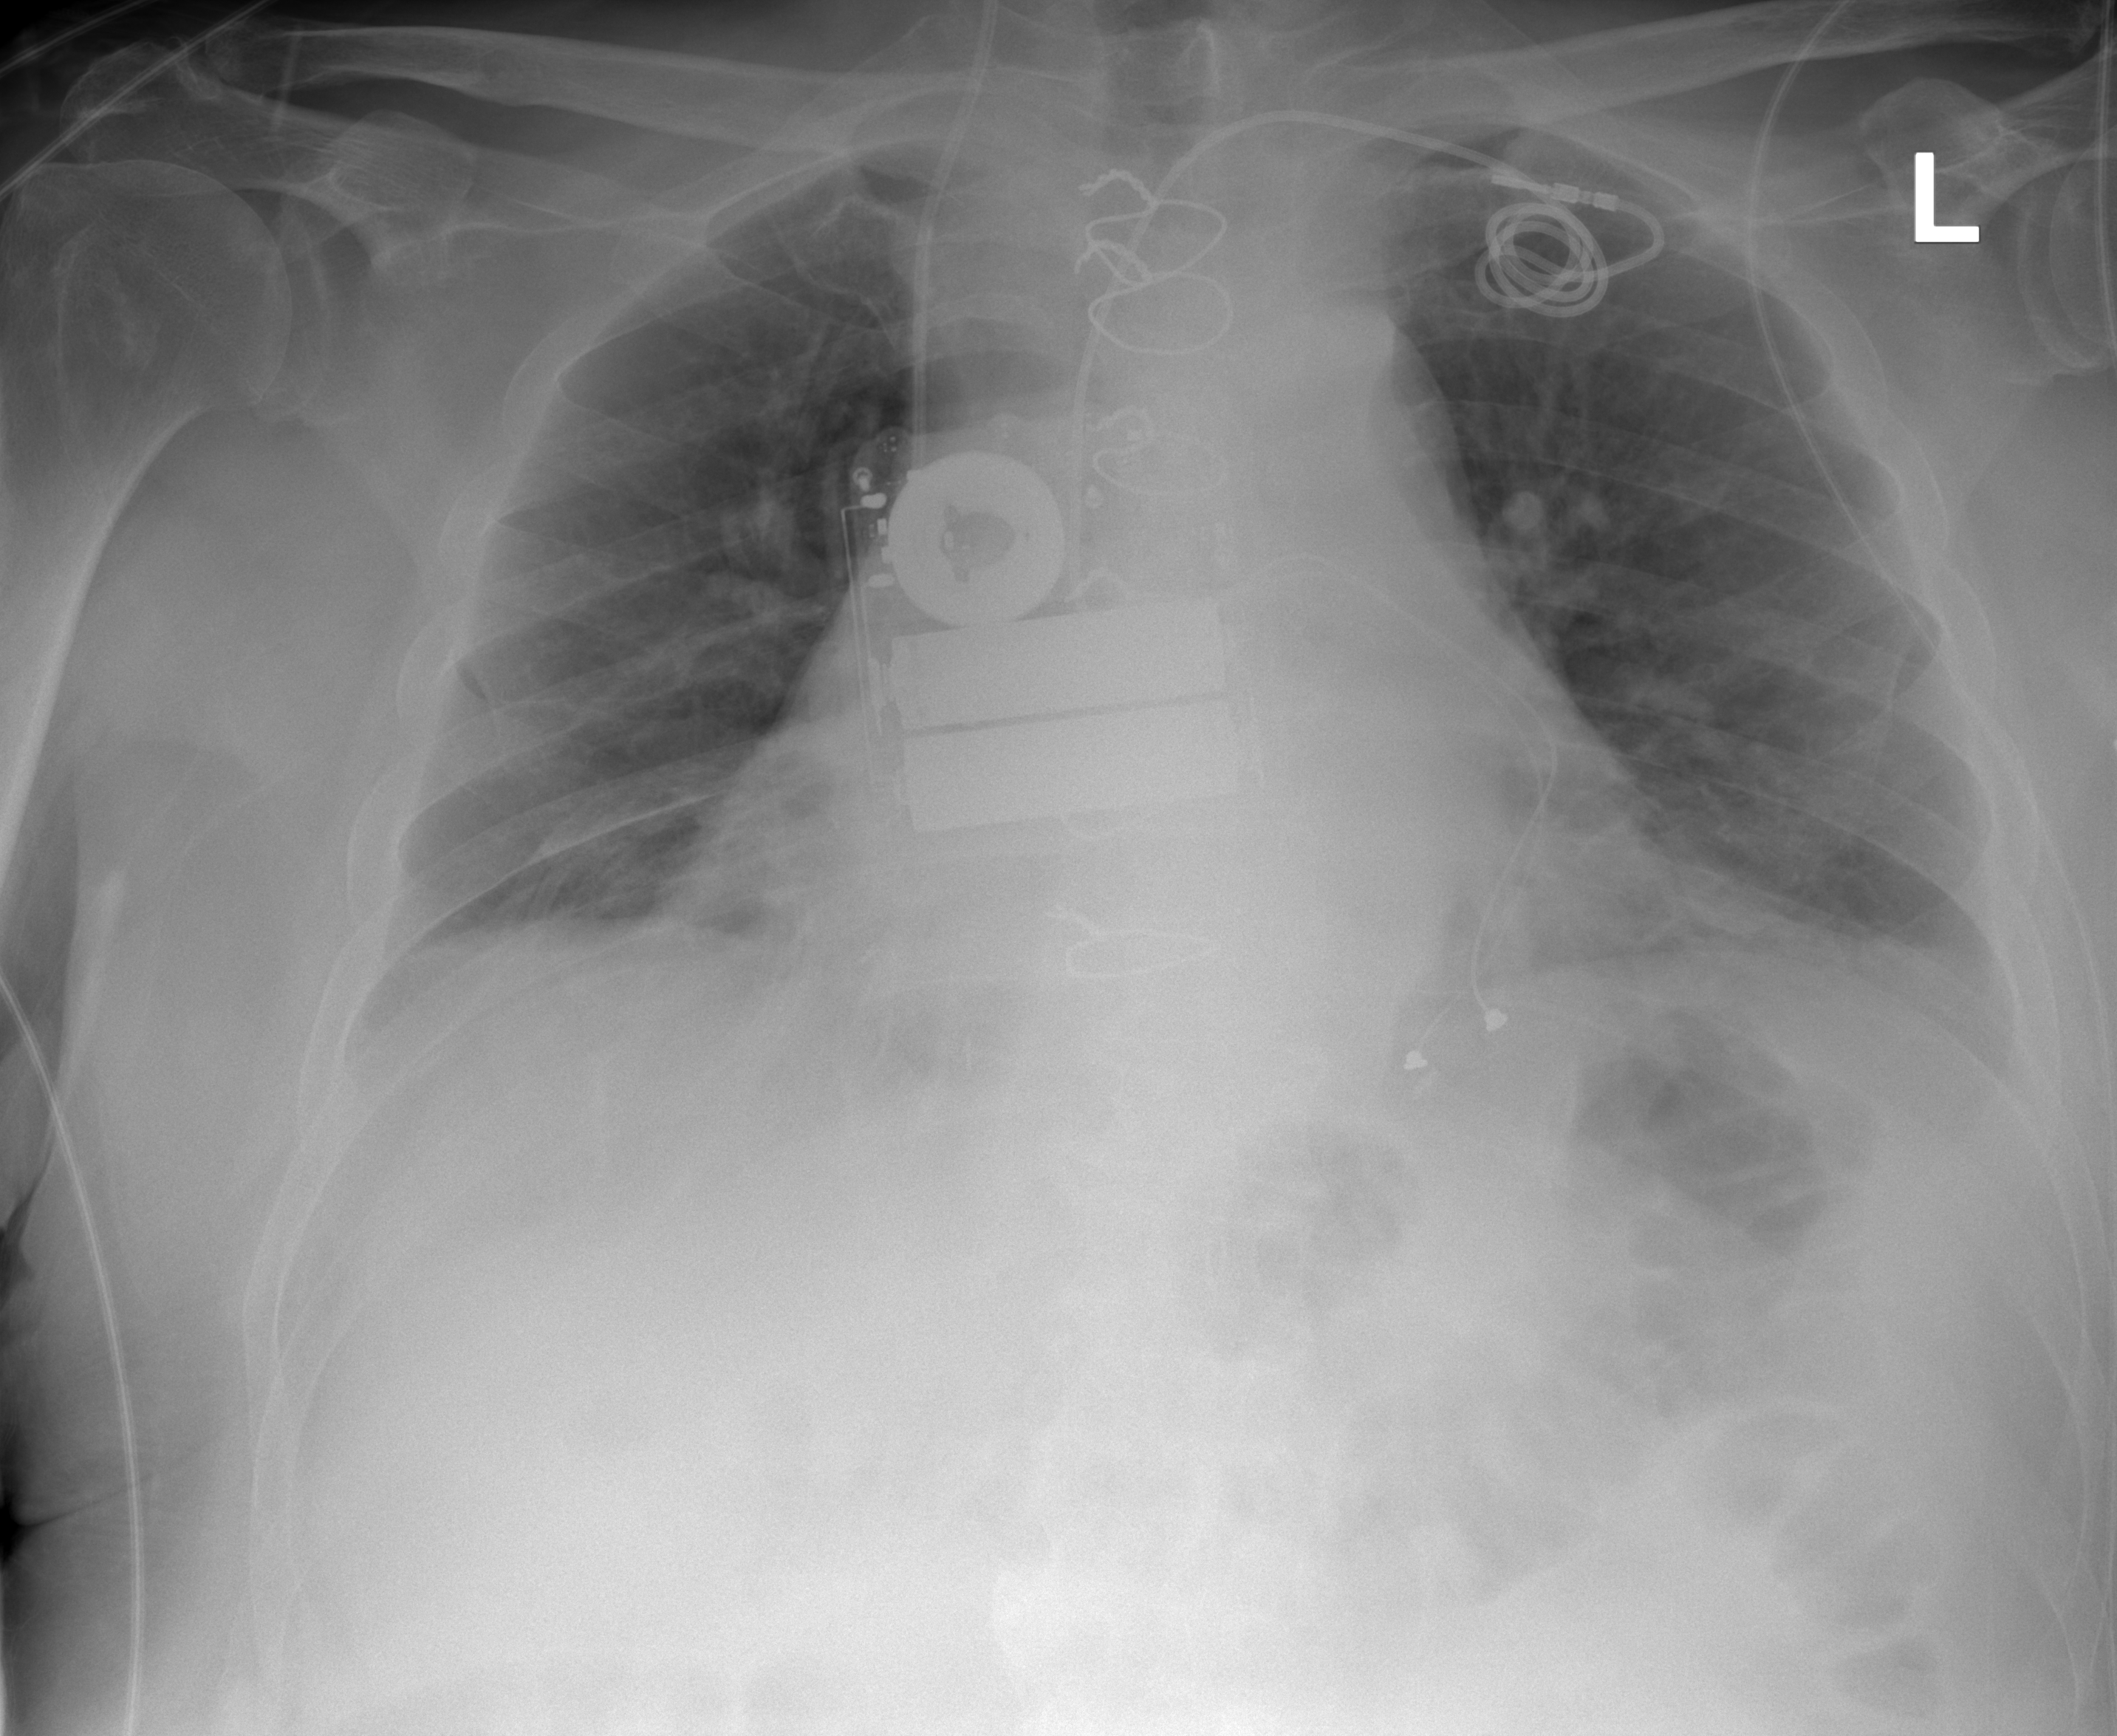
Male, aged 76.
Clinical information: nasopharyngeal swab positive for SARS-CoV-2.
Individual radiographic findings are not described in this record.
Chest radiograph, AP view.
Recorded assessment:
Abnormal finding present.